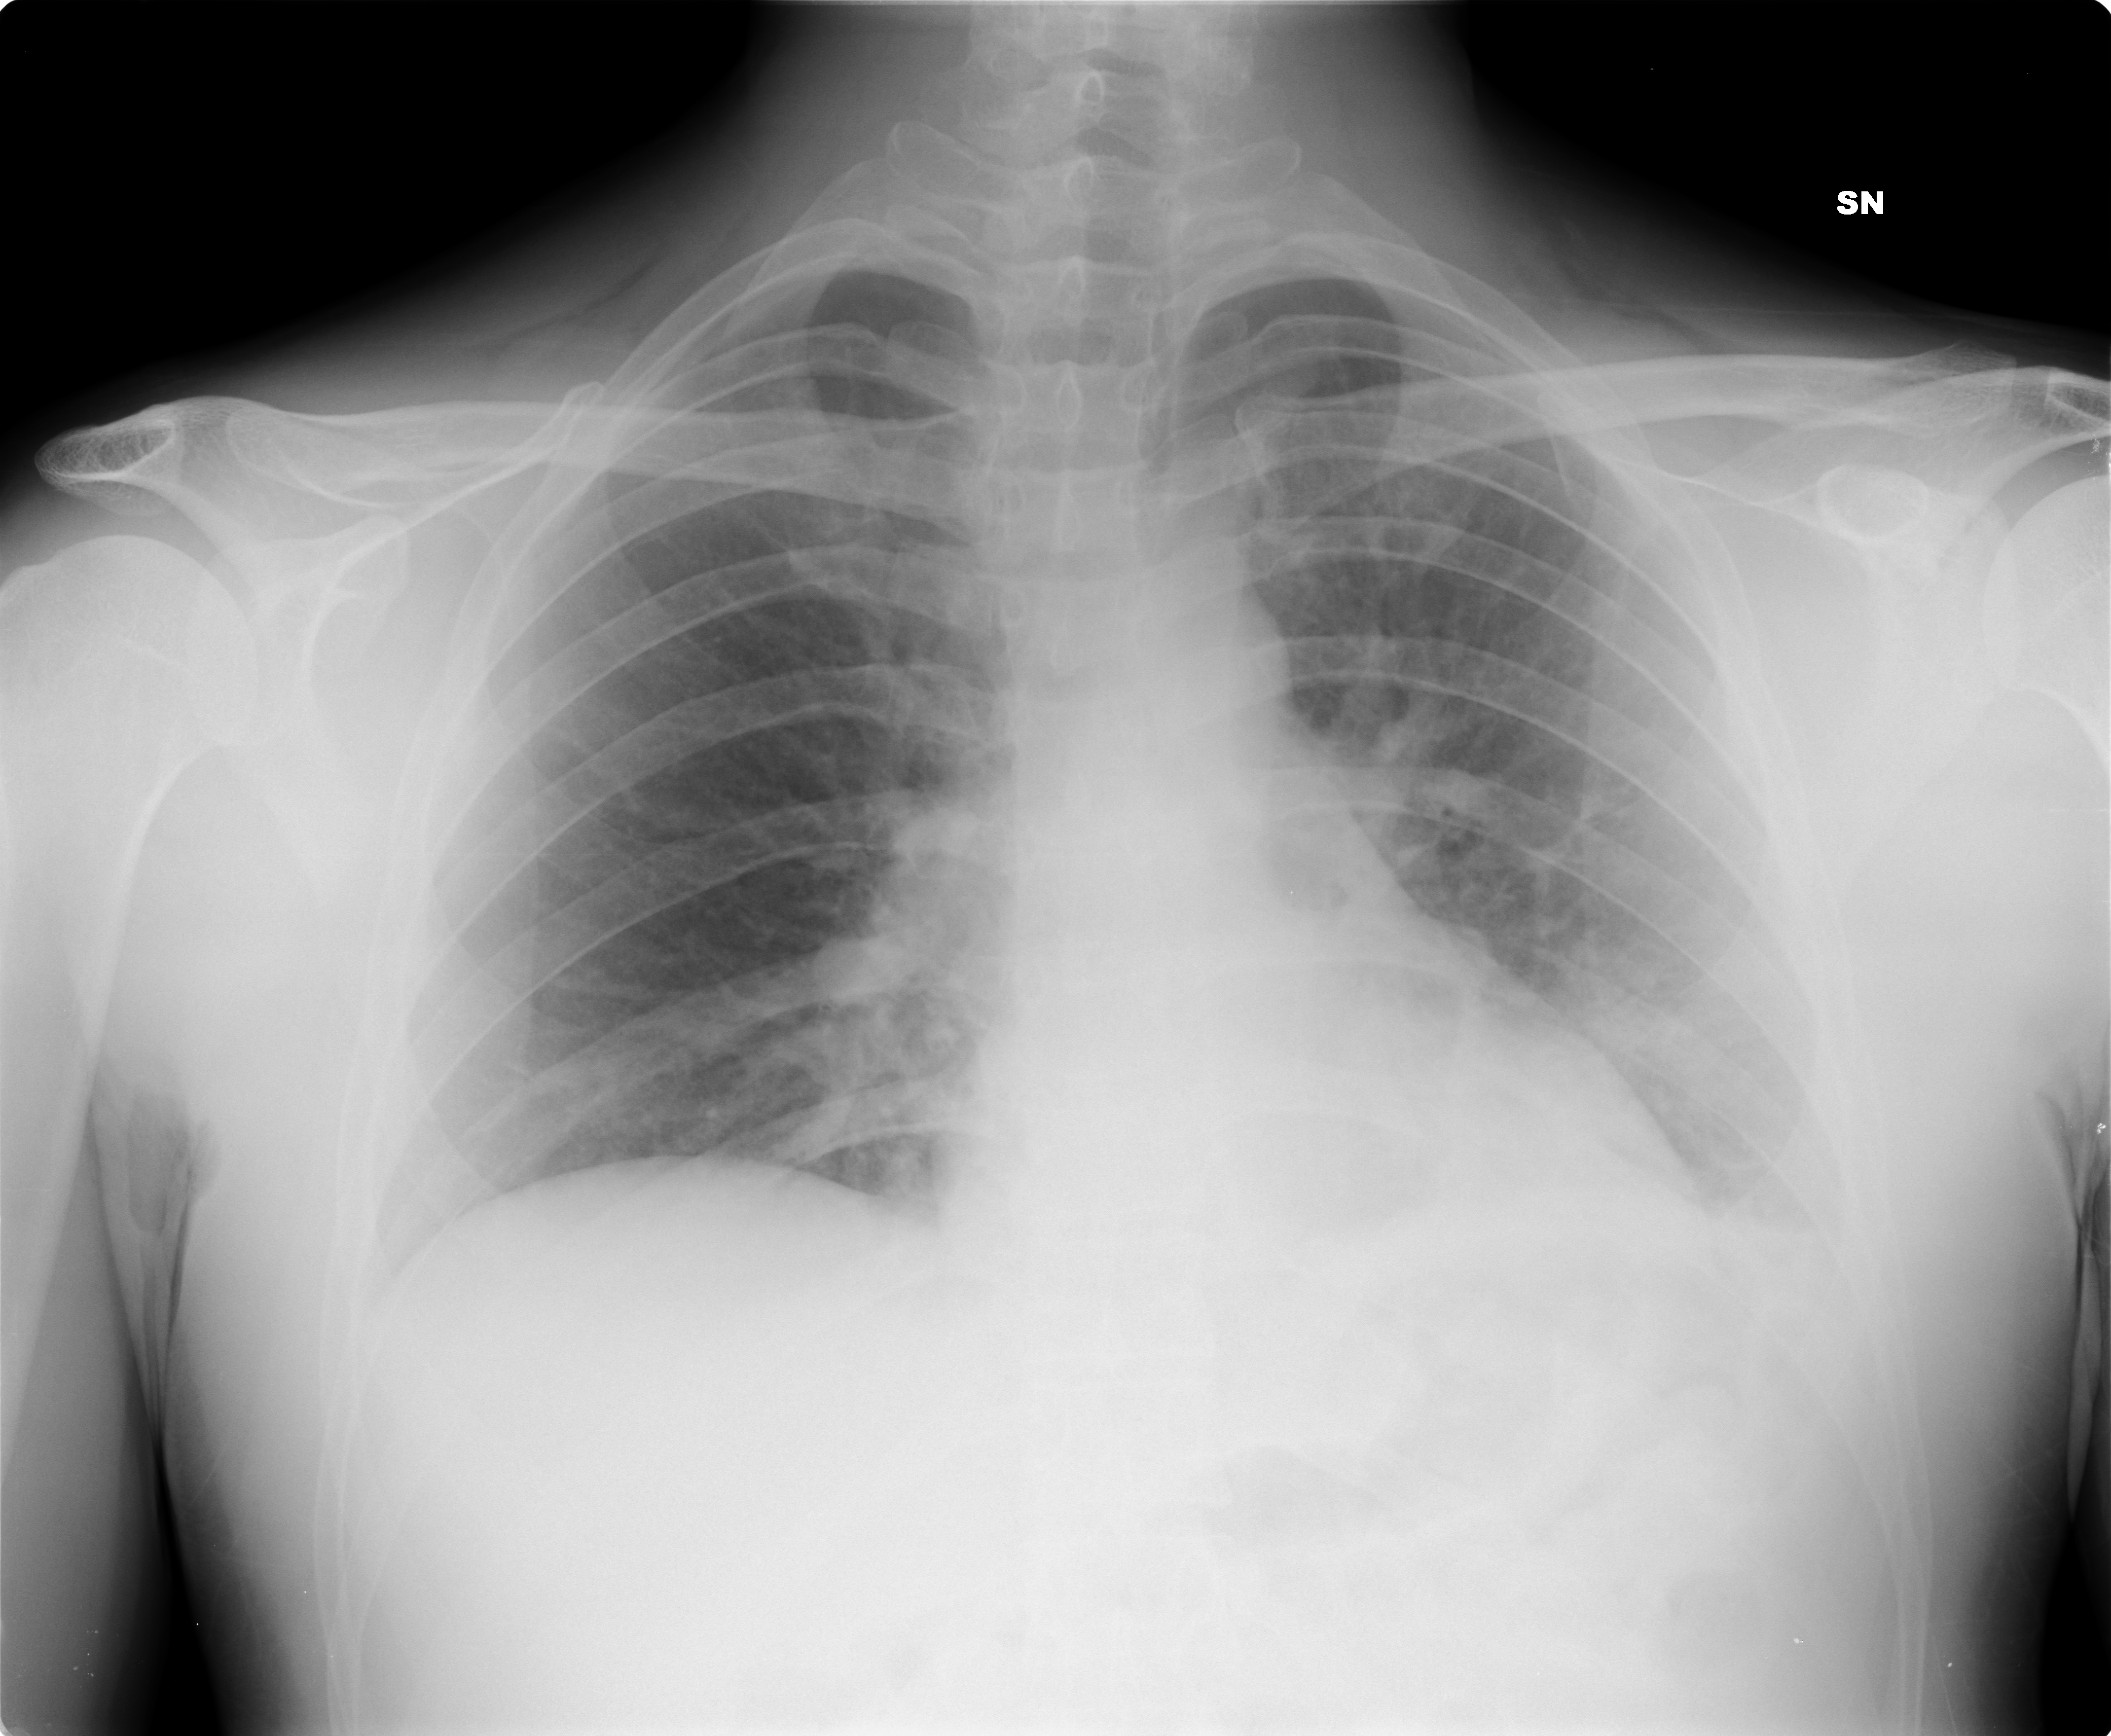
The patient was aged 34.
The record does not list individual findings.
{
  "exam": "chest X-ray",
  "sex": "male",
  "radiologist_review": "abnormal finding present",
  "covid19_swab": "positive"
}